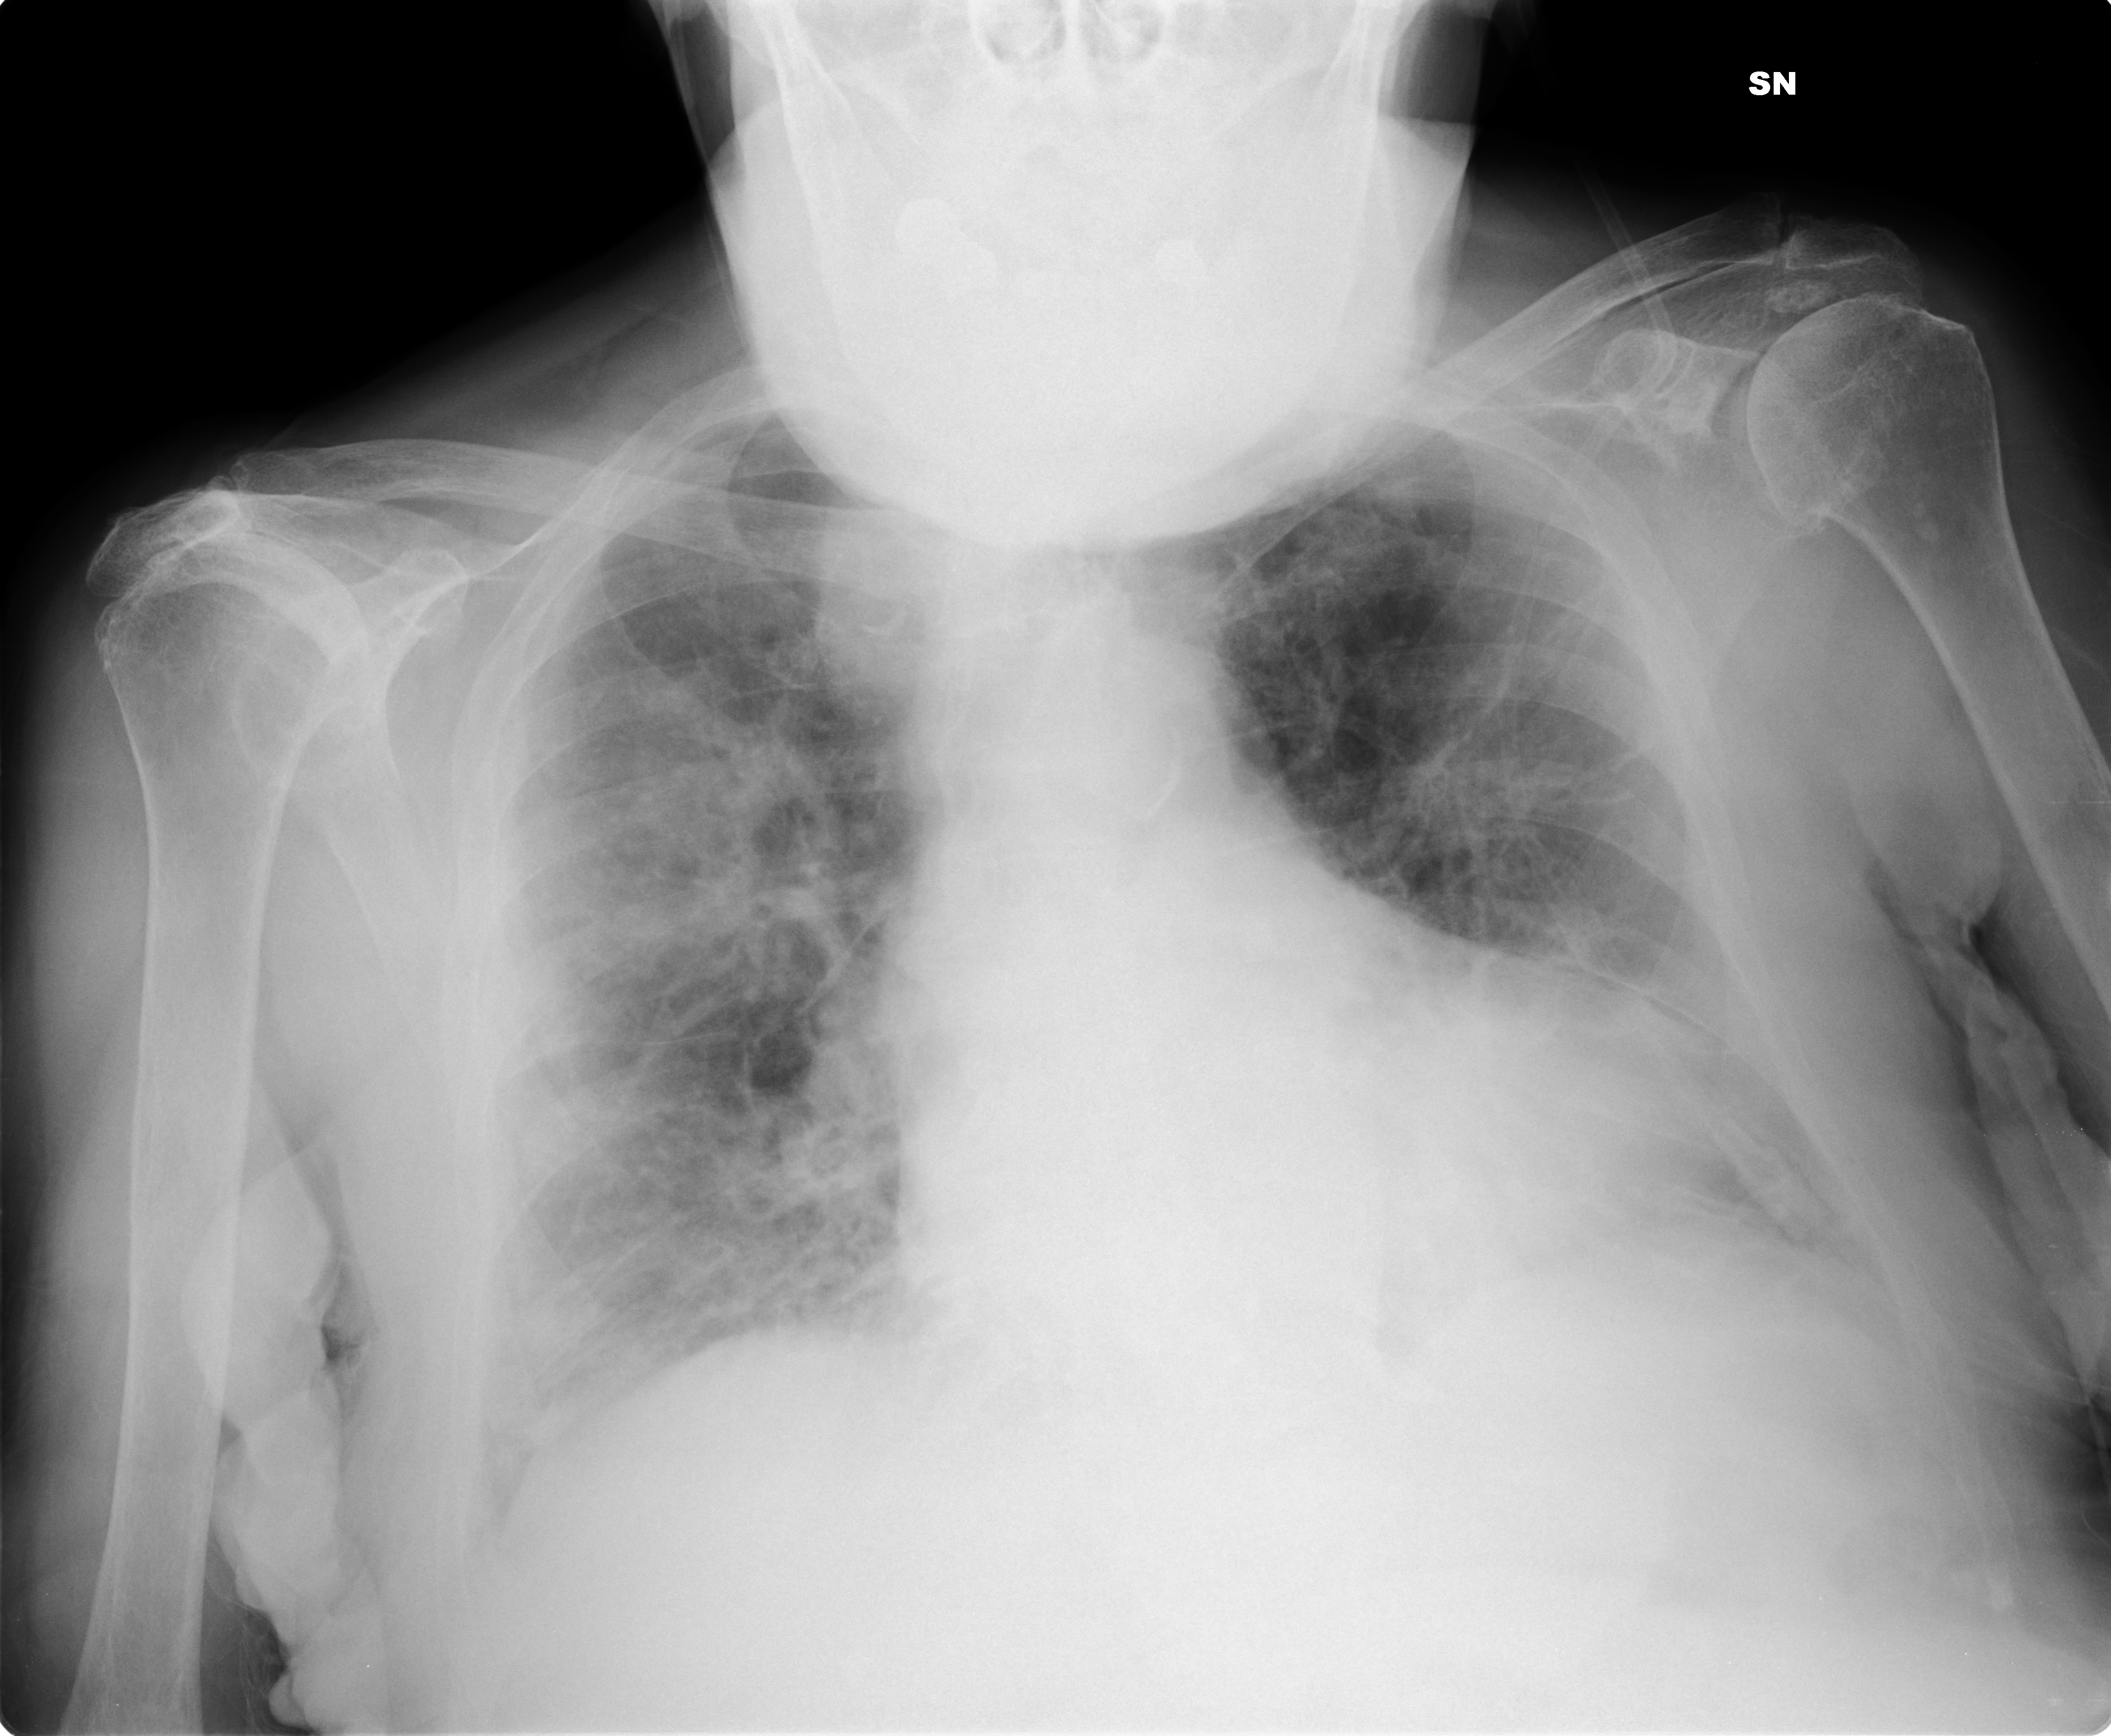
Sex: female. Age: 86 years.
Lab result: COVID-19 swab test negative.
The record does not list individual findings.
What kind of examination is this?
Chest X-ray.
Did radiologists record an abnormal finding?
Yes. A radiological abnormality was recorded on review by radiologists.